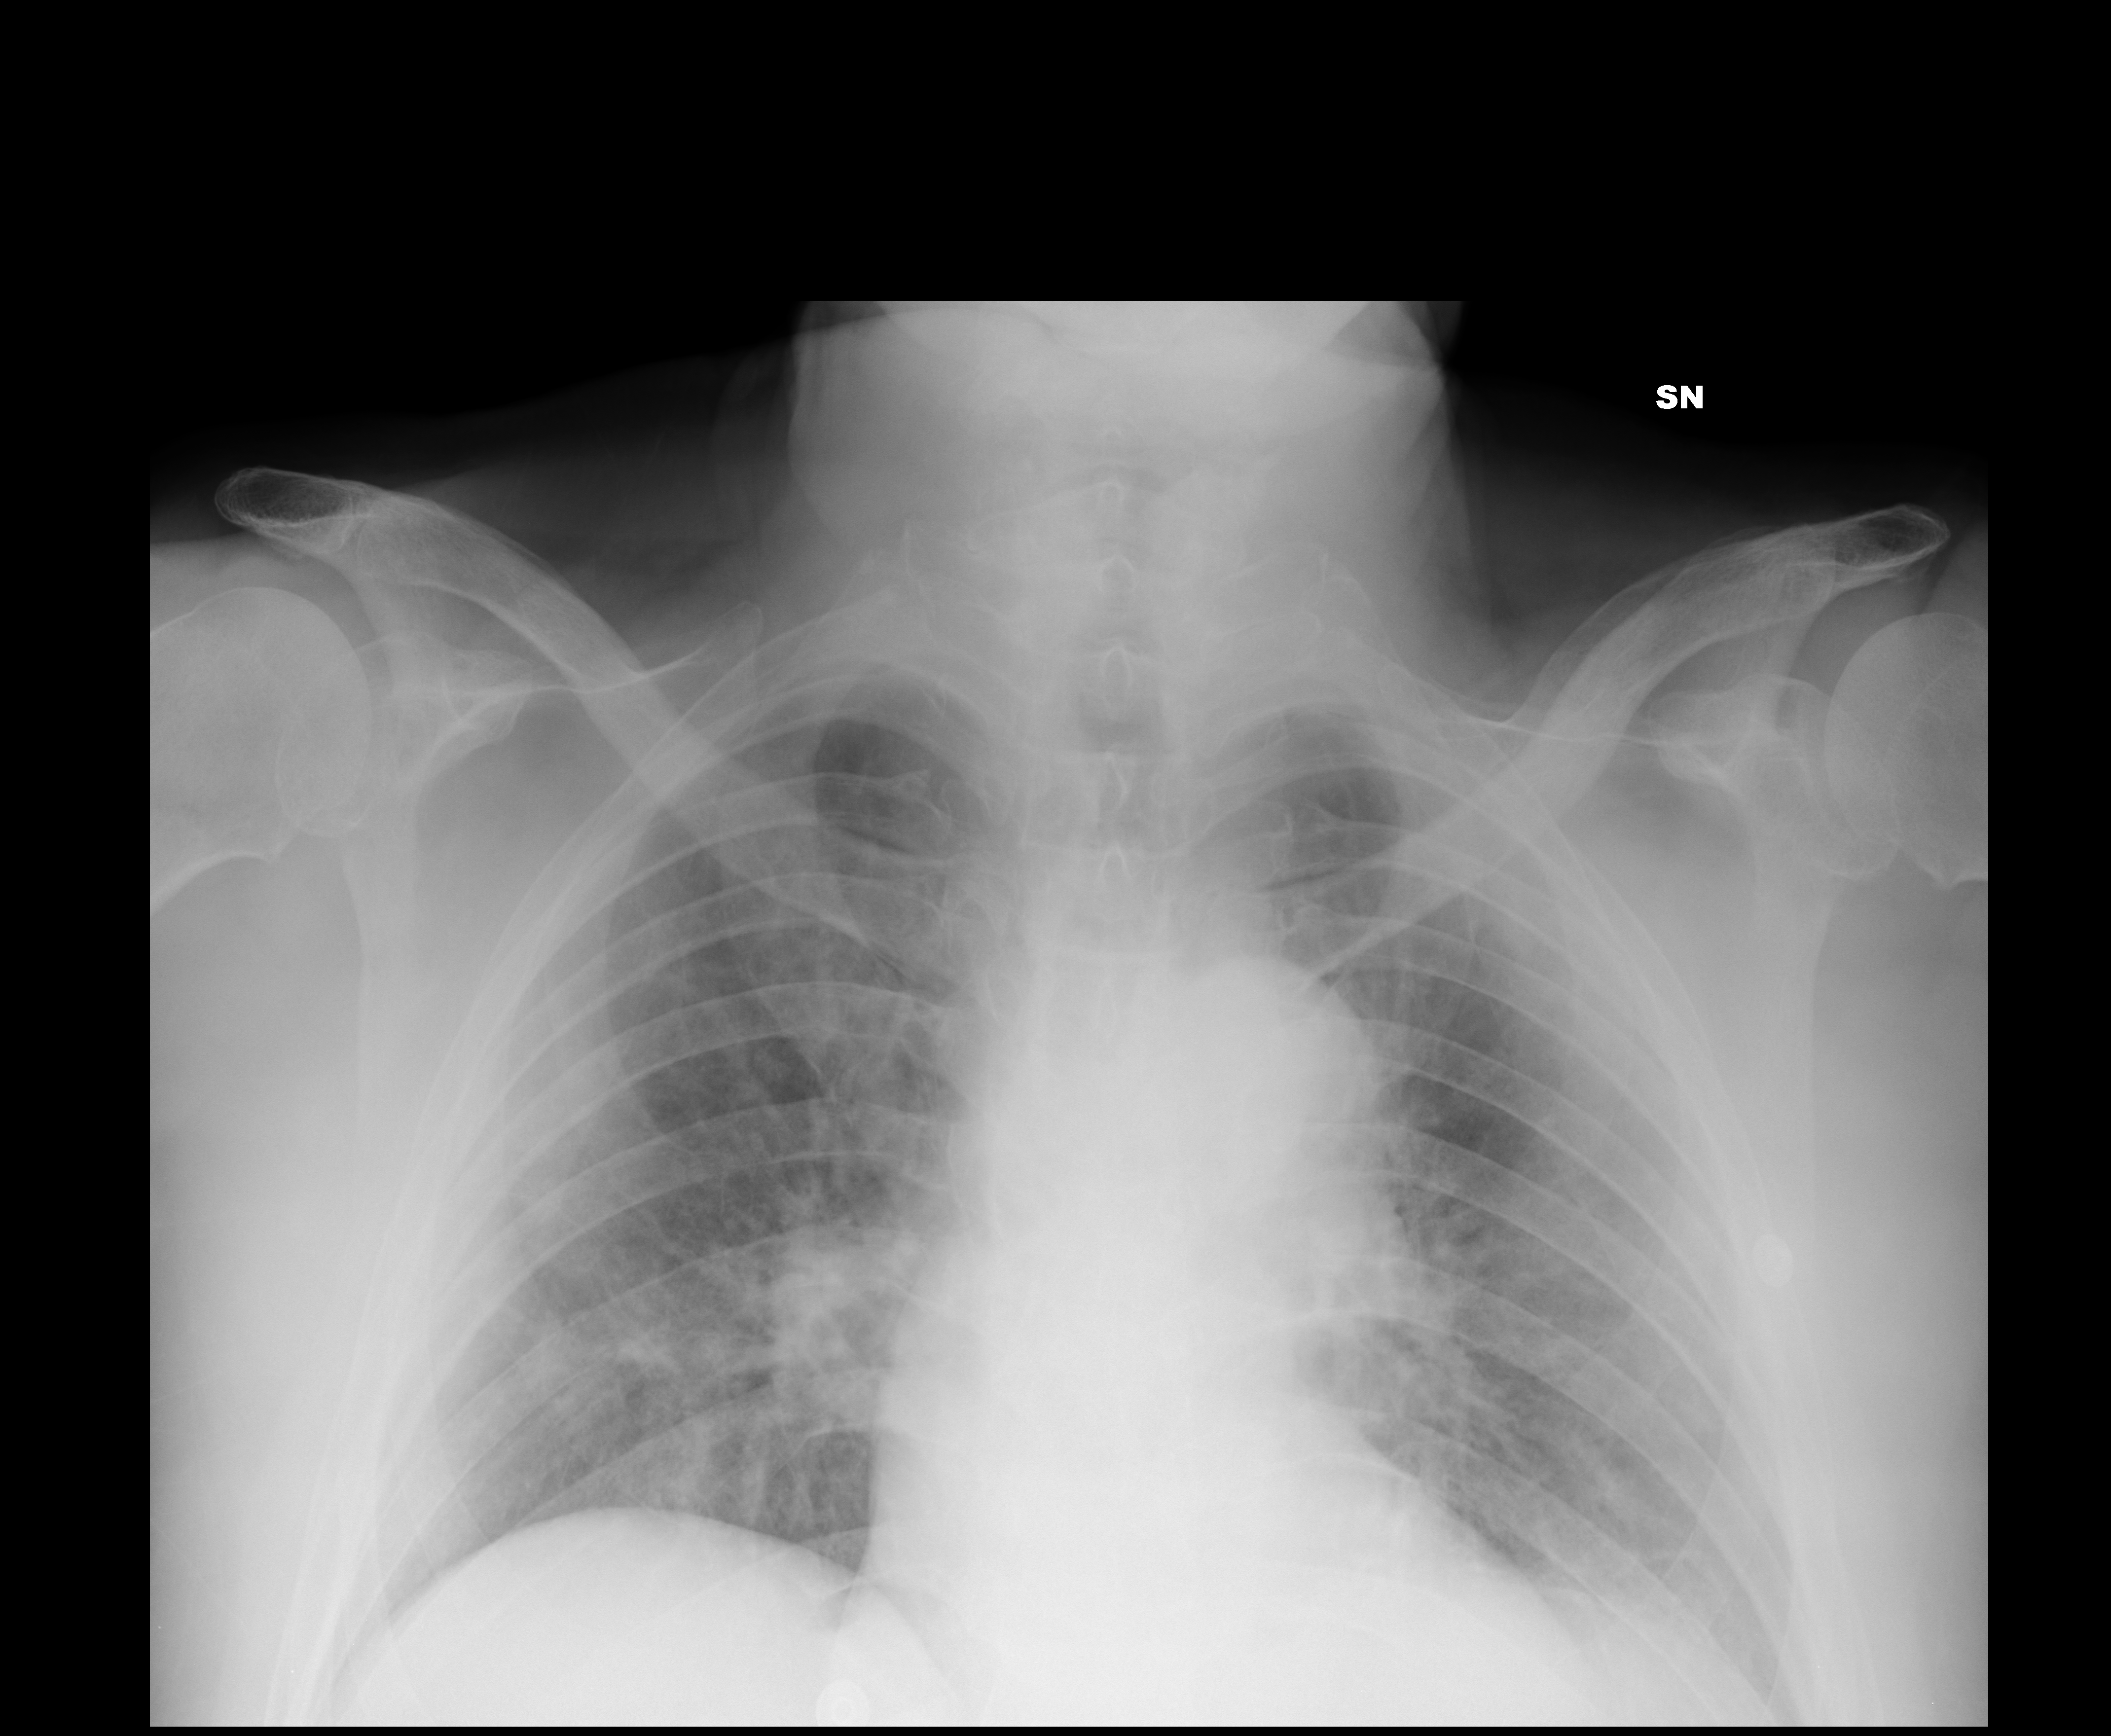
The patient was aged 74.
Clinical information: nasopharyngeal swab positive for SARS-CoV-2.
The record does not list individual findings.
Plain film of the chest.
The examination was labelled abnormal by radiologists.